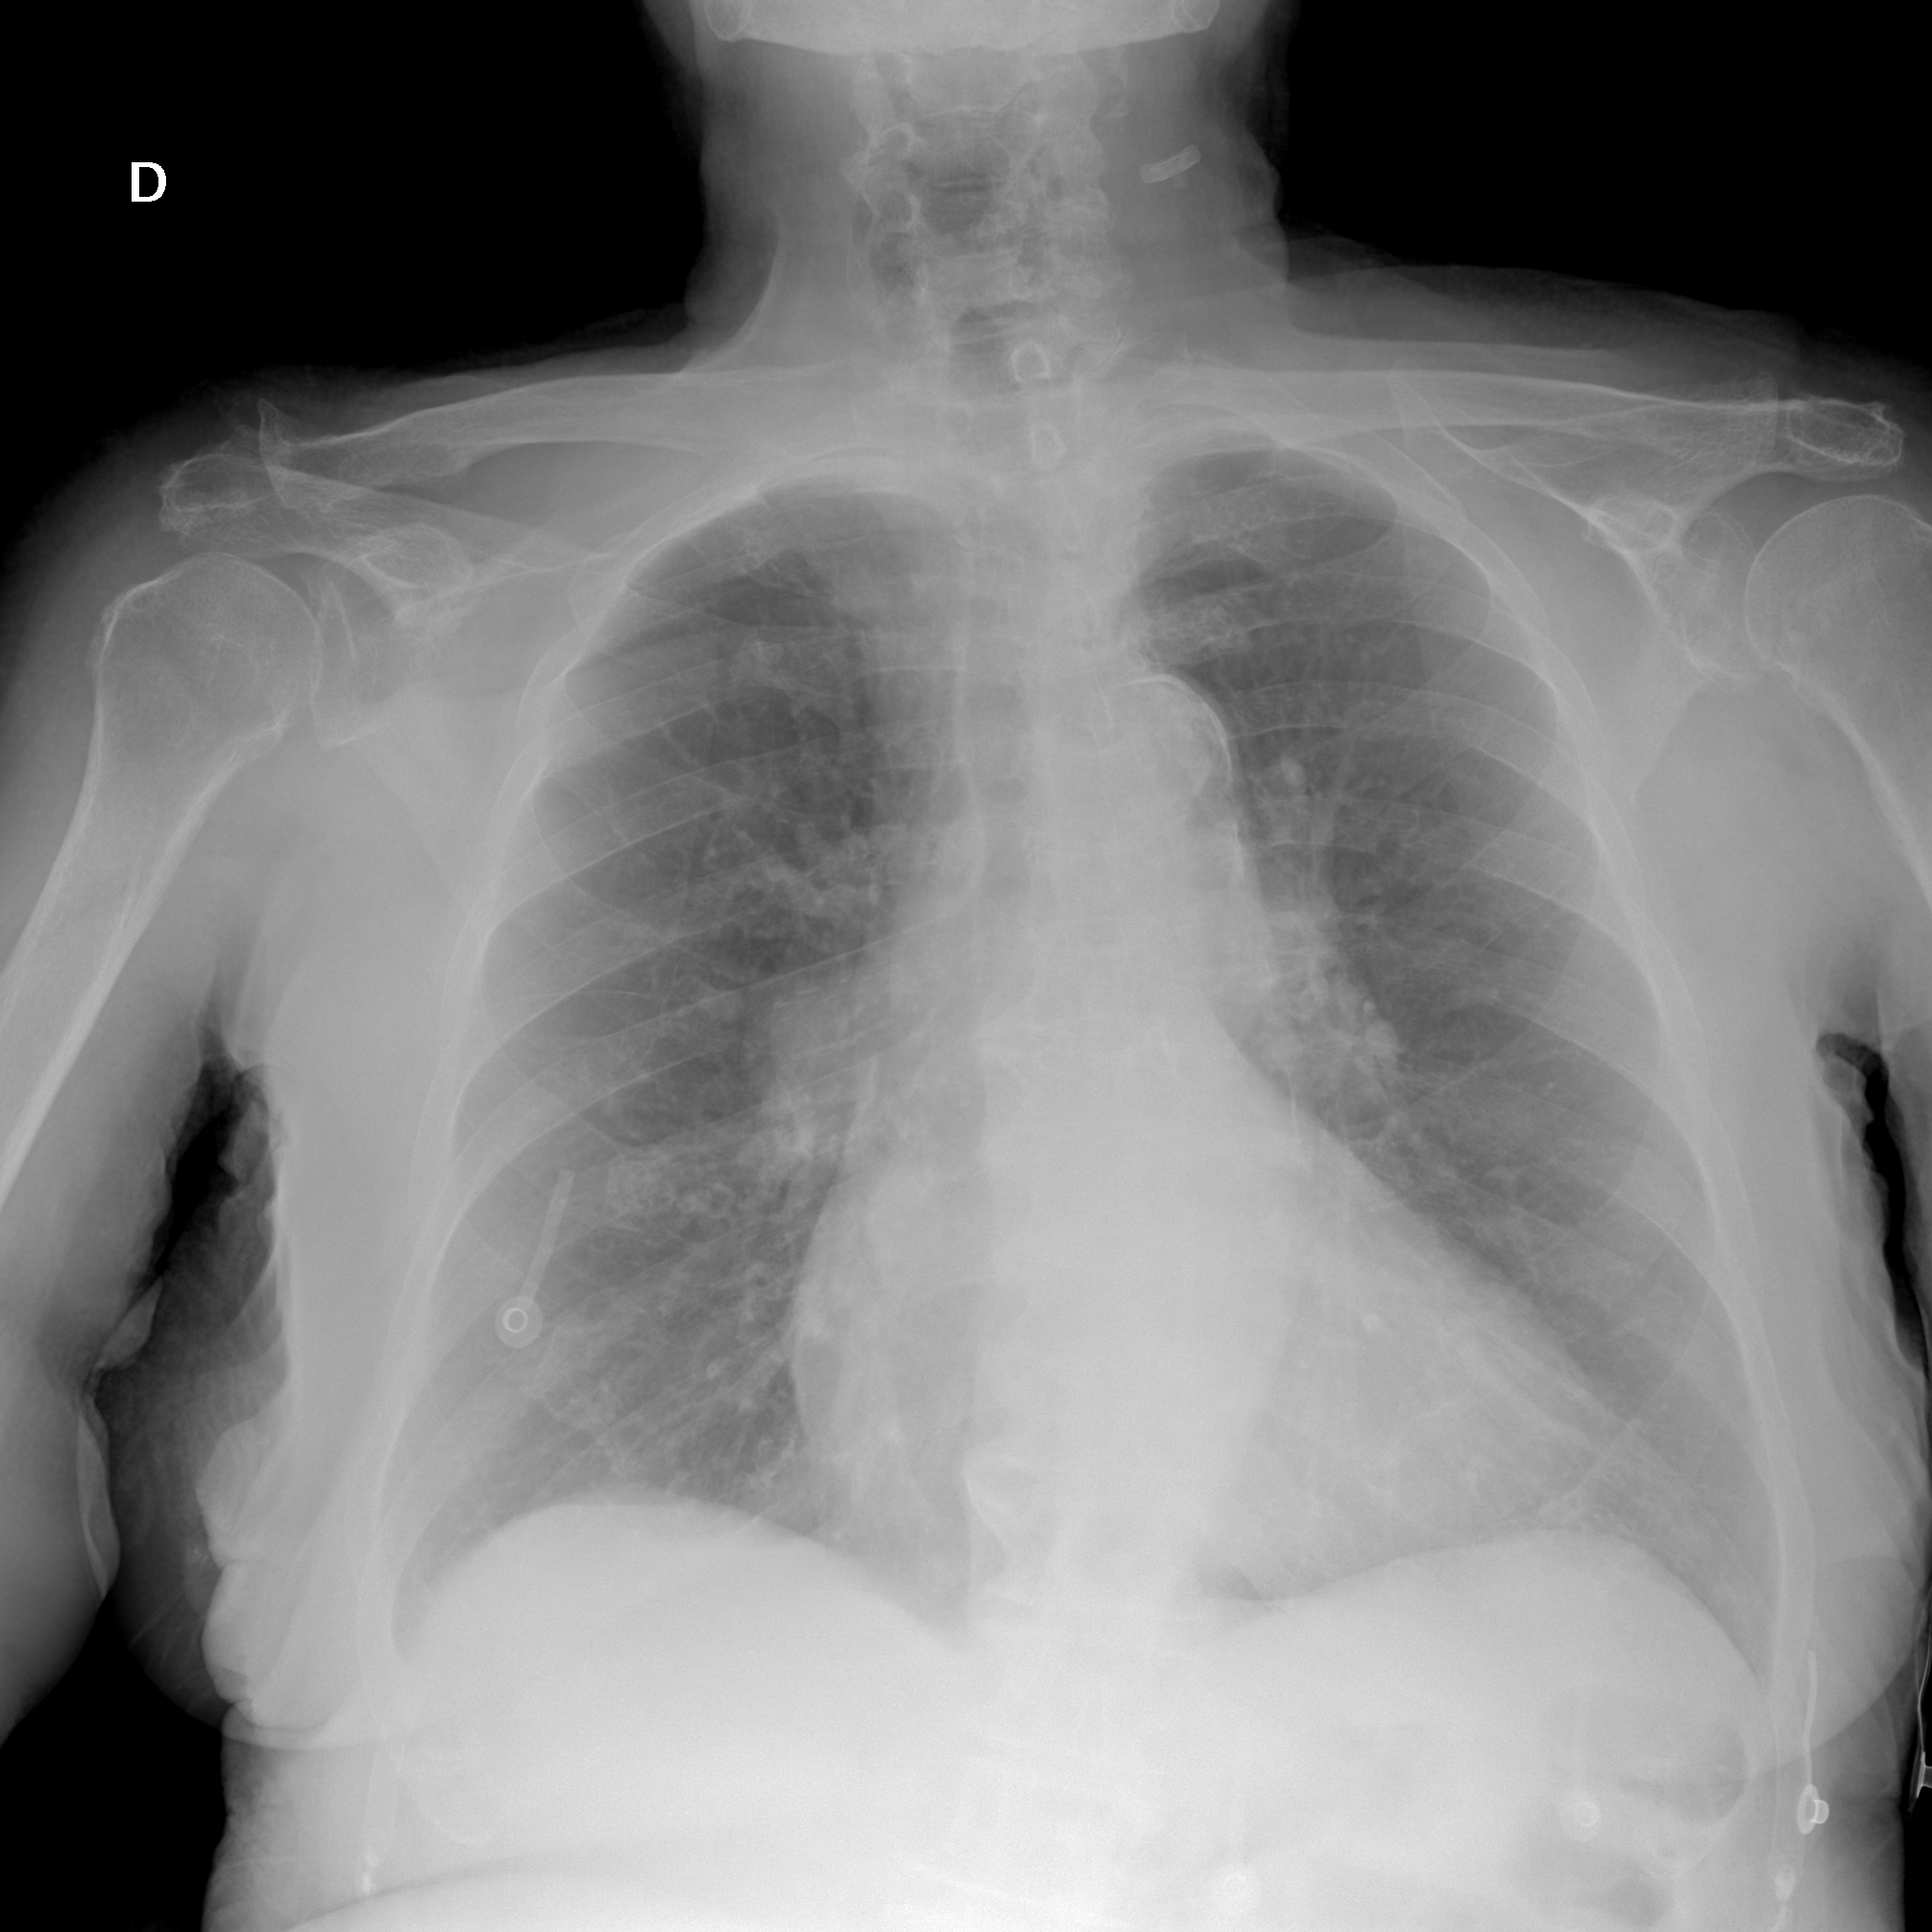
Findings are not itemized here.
Study: chest X-ray
View: AP
SARS-CoV-2 swab result: negative
Finding label: no apparent lung pathology